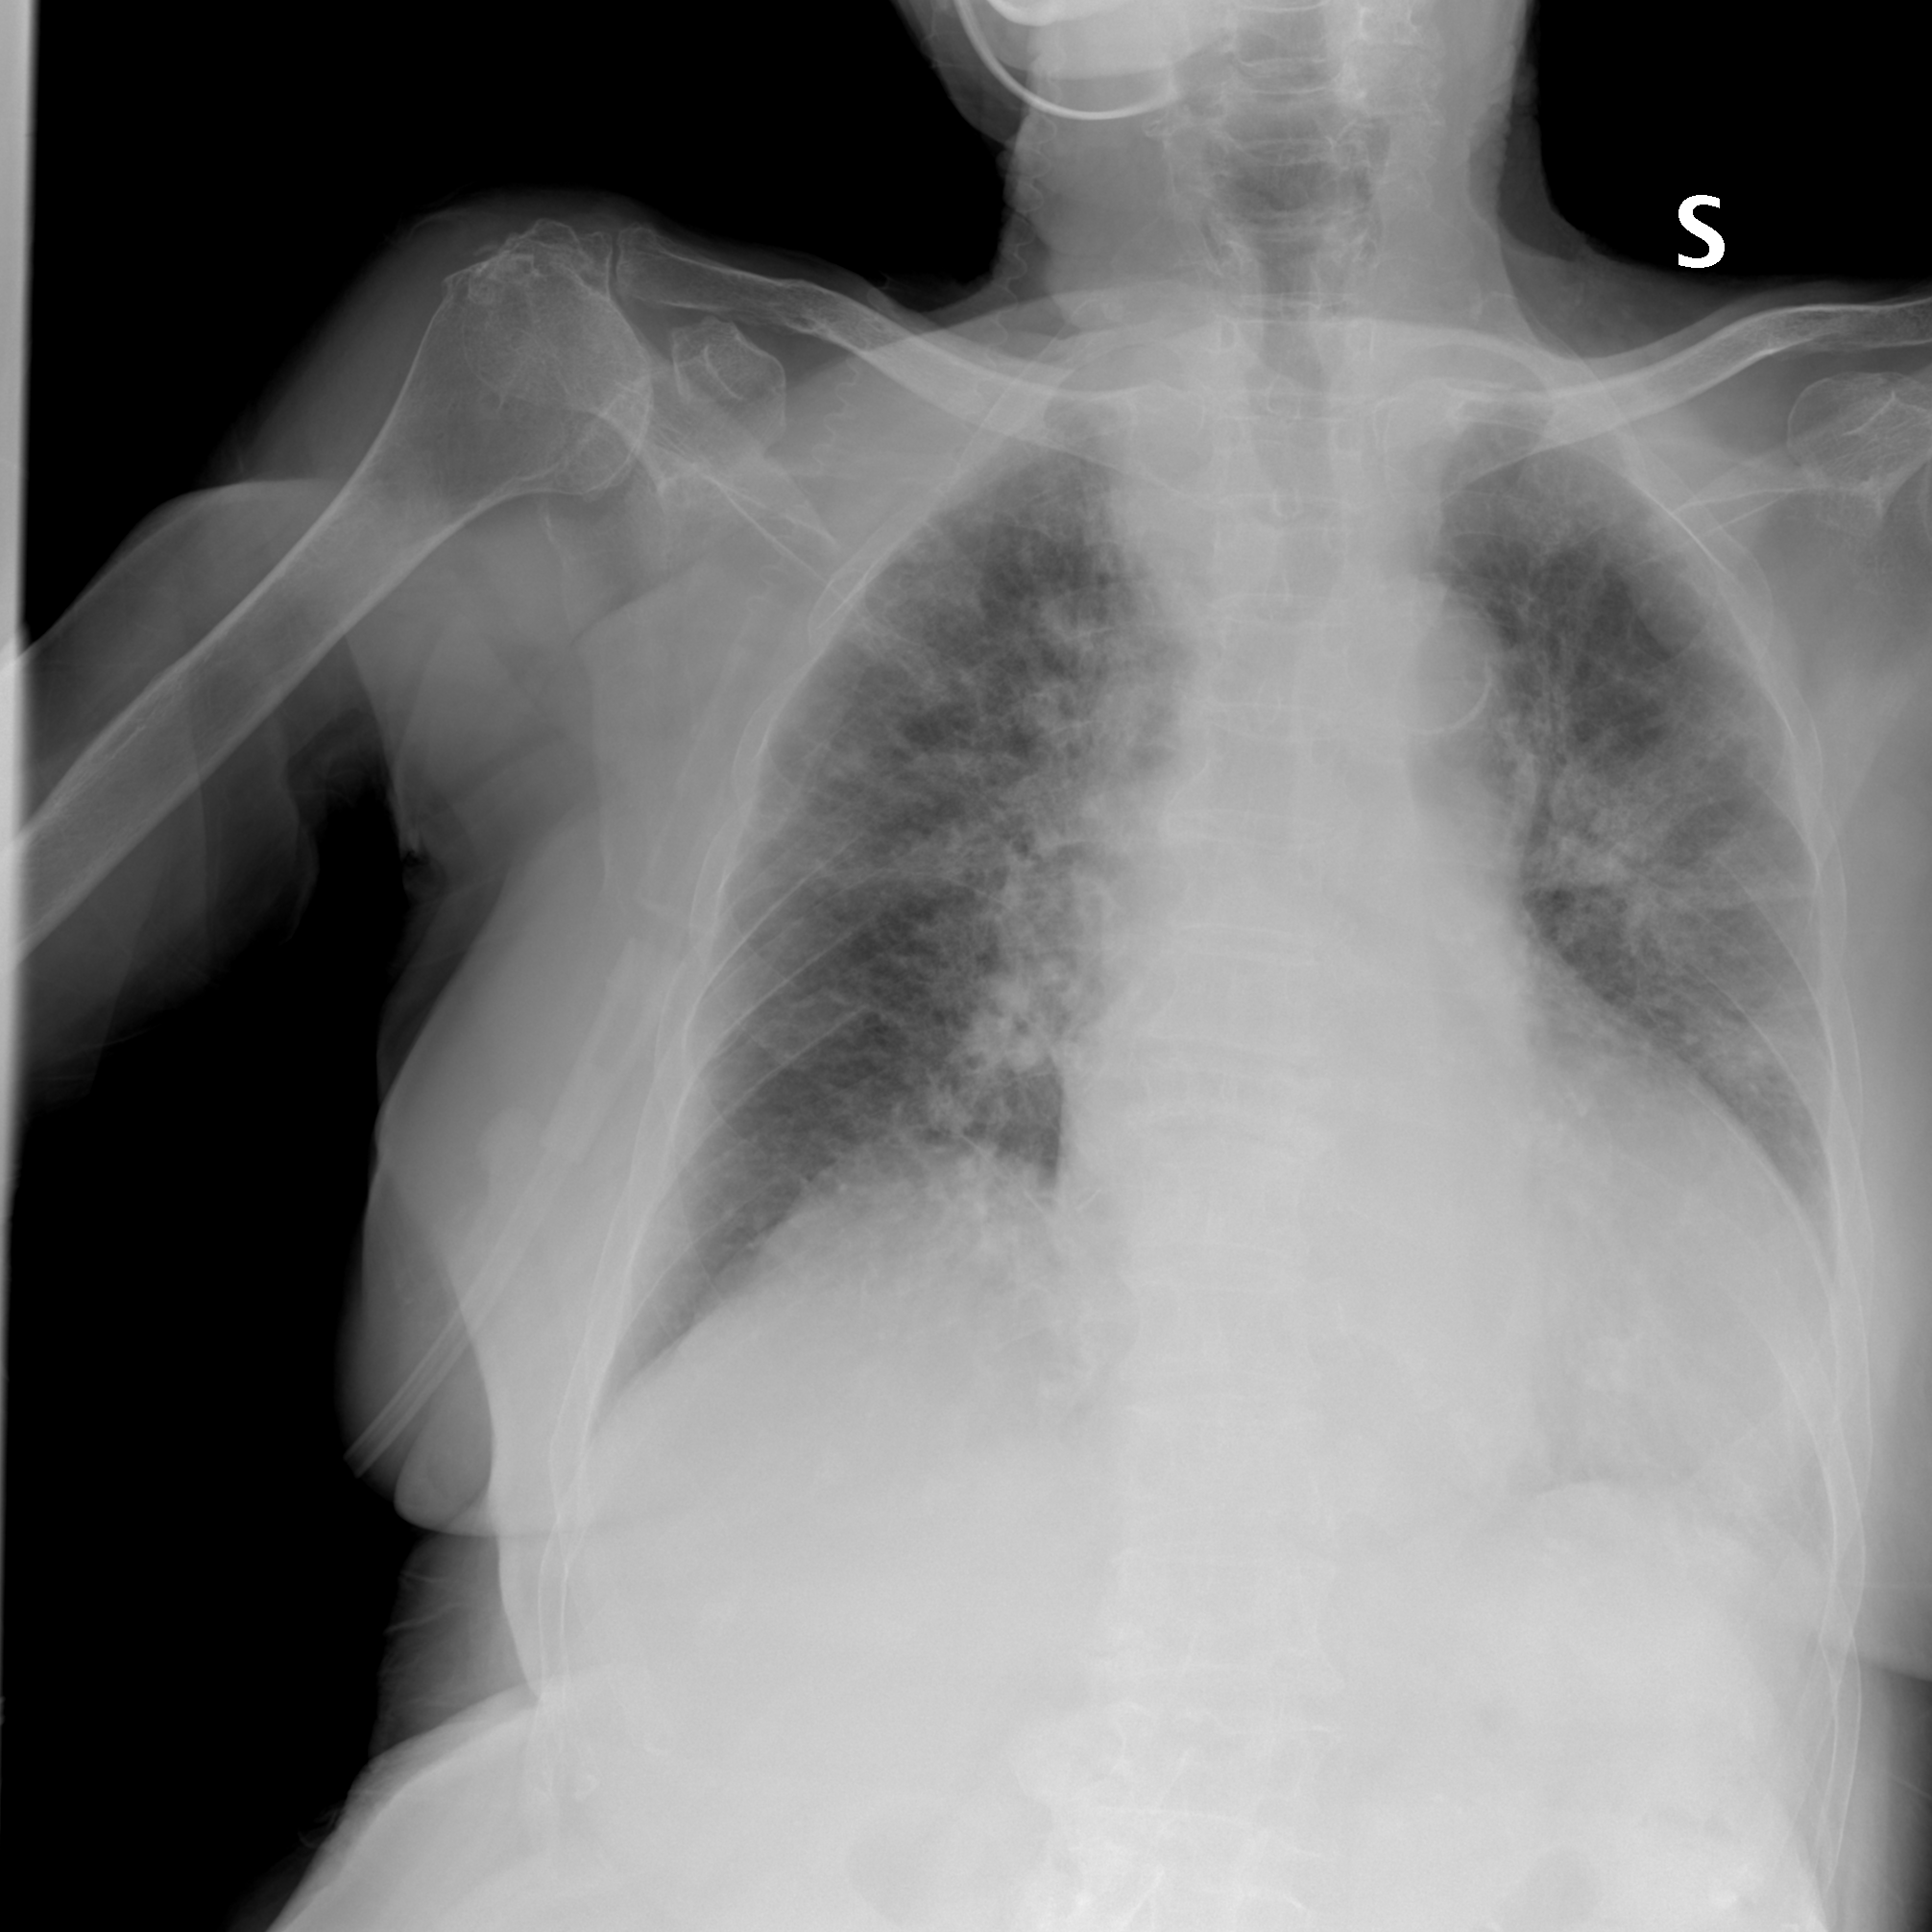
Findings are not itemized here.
{"exam": "chest X-ray", "projection": "AP (anteroposterior)", "covid19_swab": "positive"}